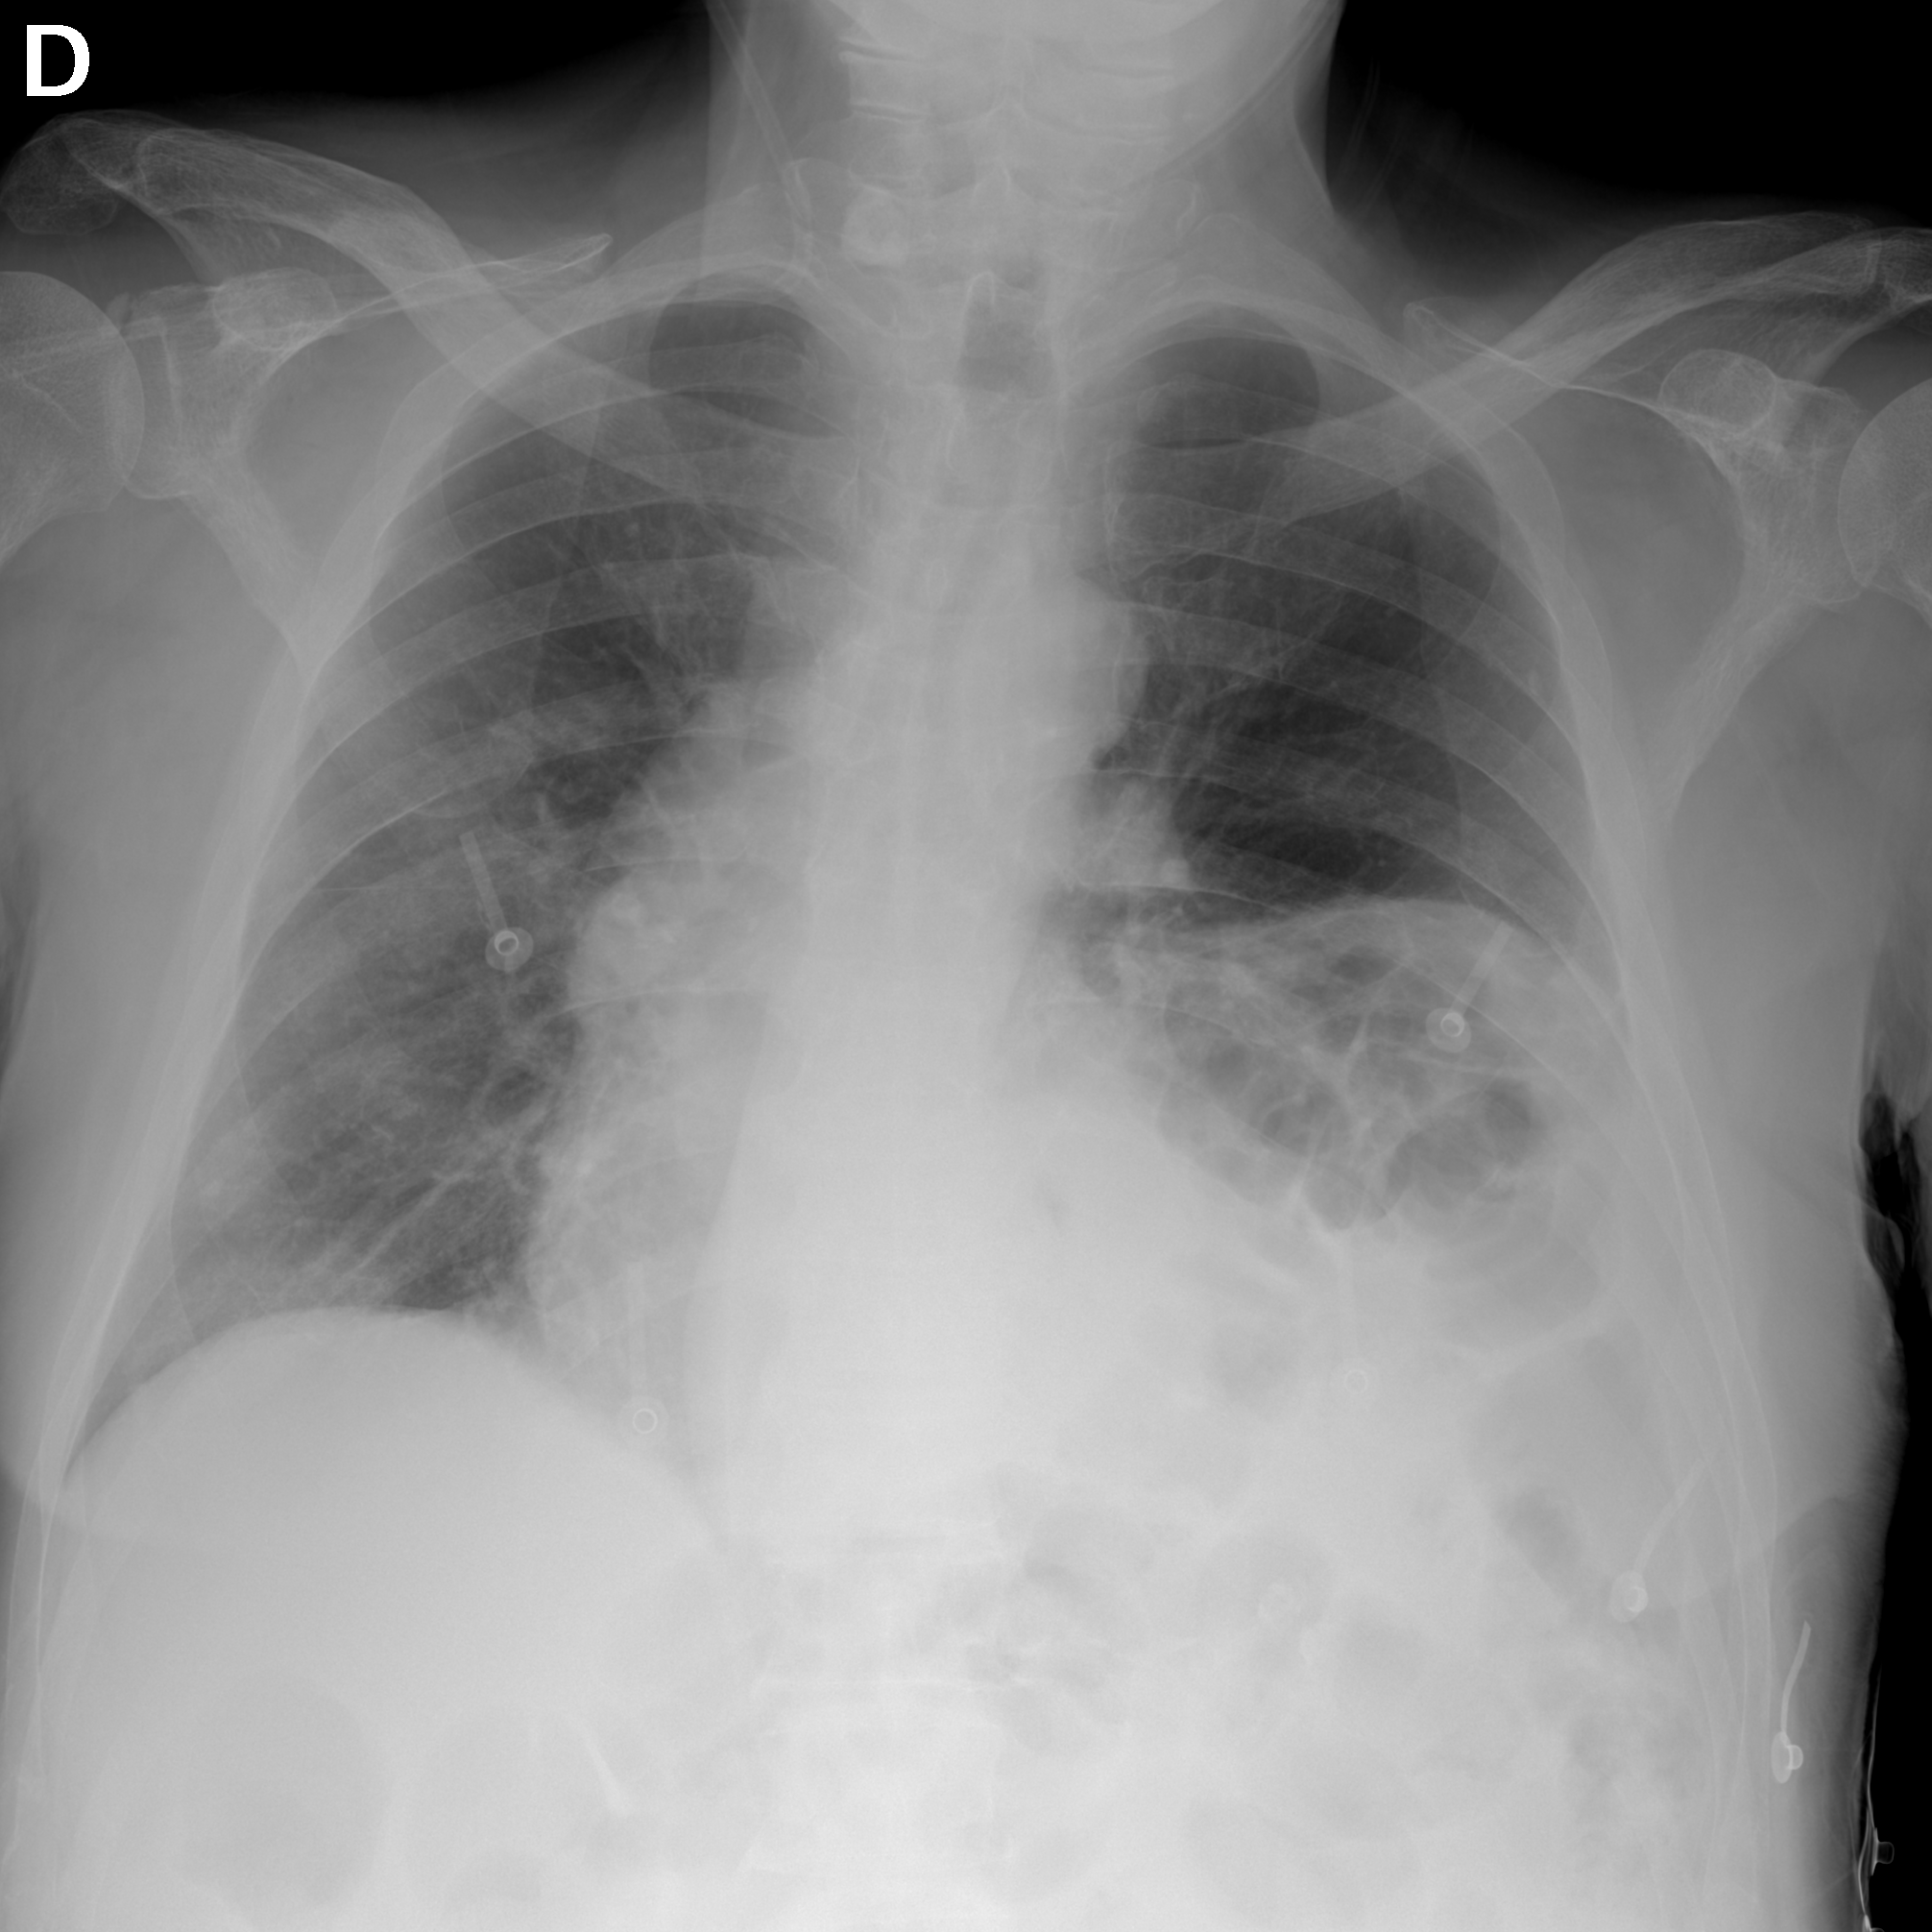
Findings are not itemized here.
Examination: chest X-ray
Projection: anteroposterior (AP)
COVID-19 swab: positive